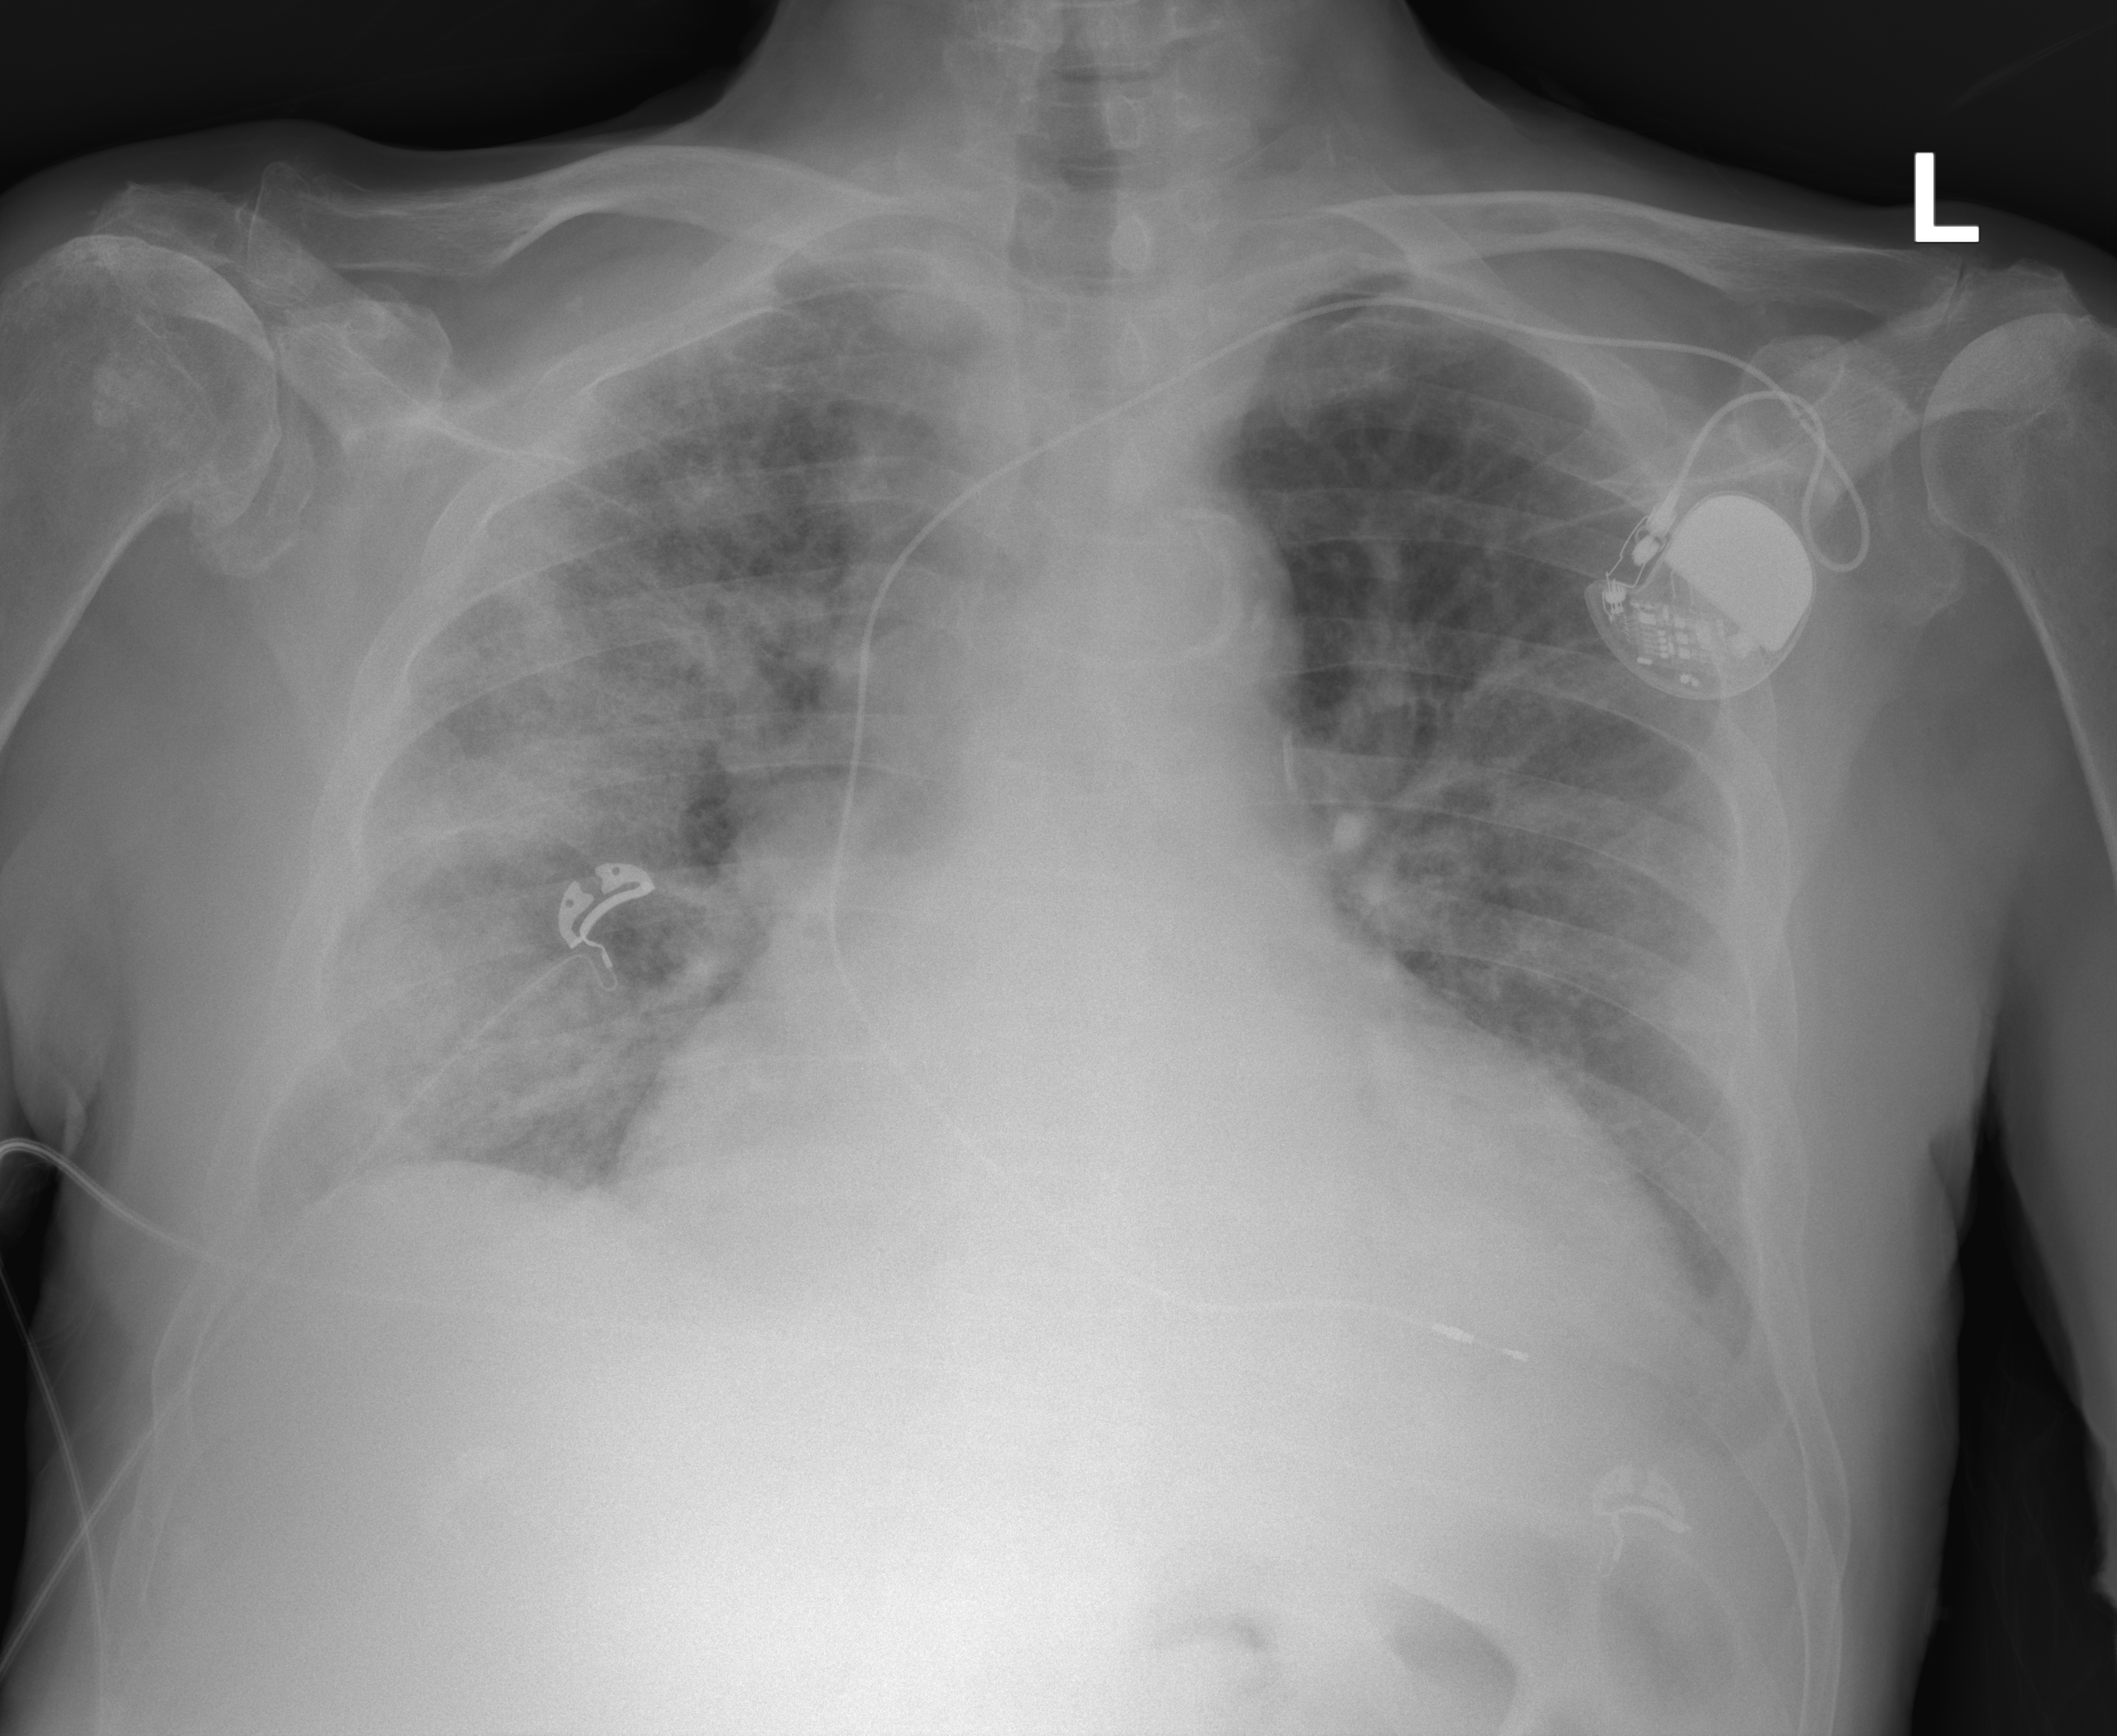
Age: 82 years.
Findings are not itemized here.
Examination: CXR
Projection: AP (anteroposterior)
Sex: male
COVID-19 swab: positive (virus detected)
Recorded assessment: abnormal (finding recorded)